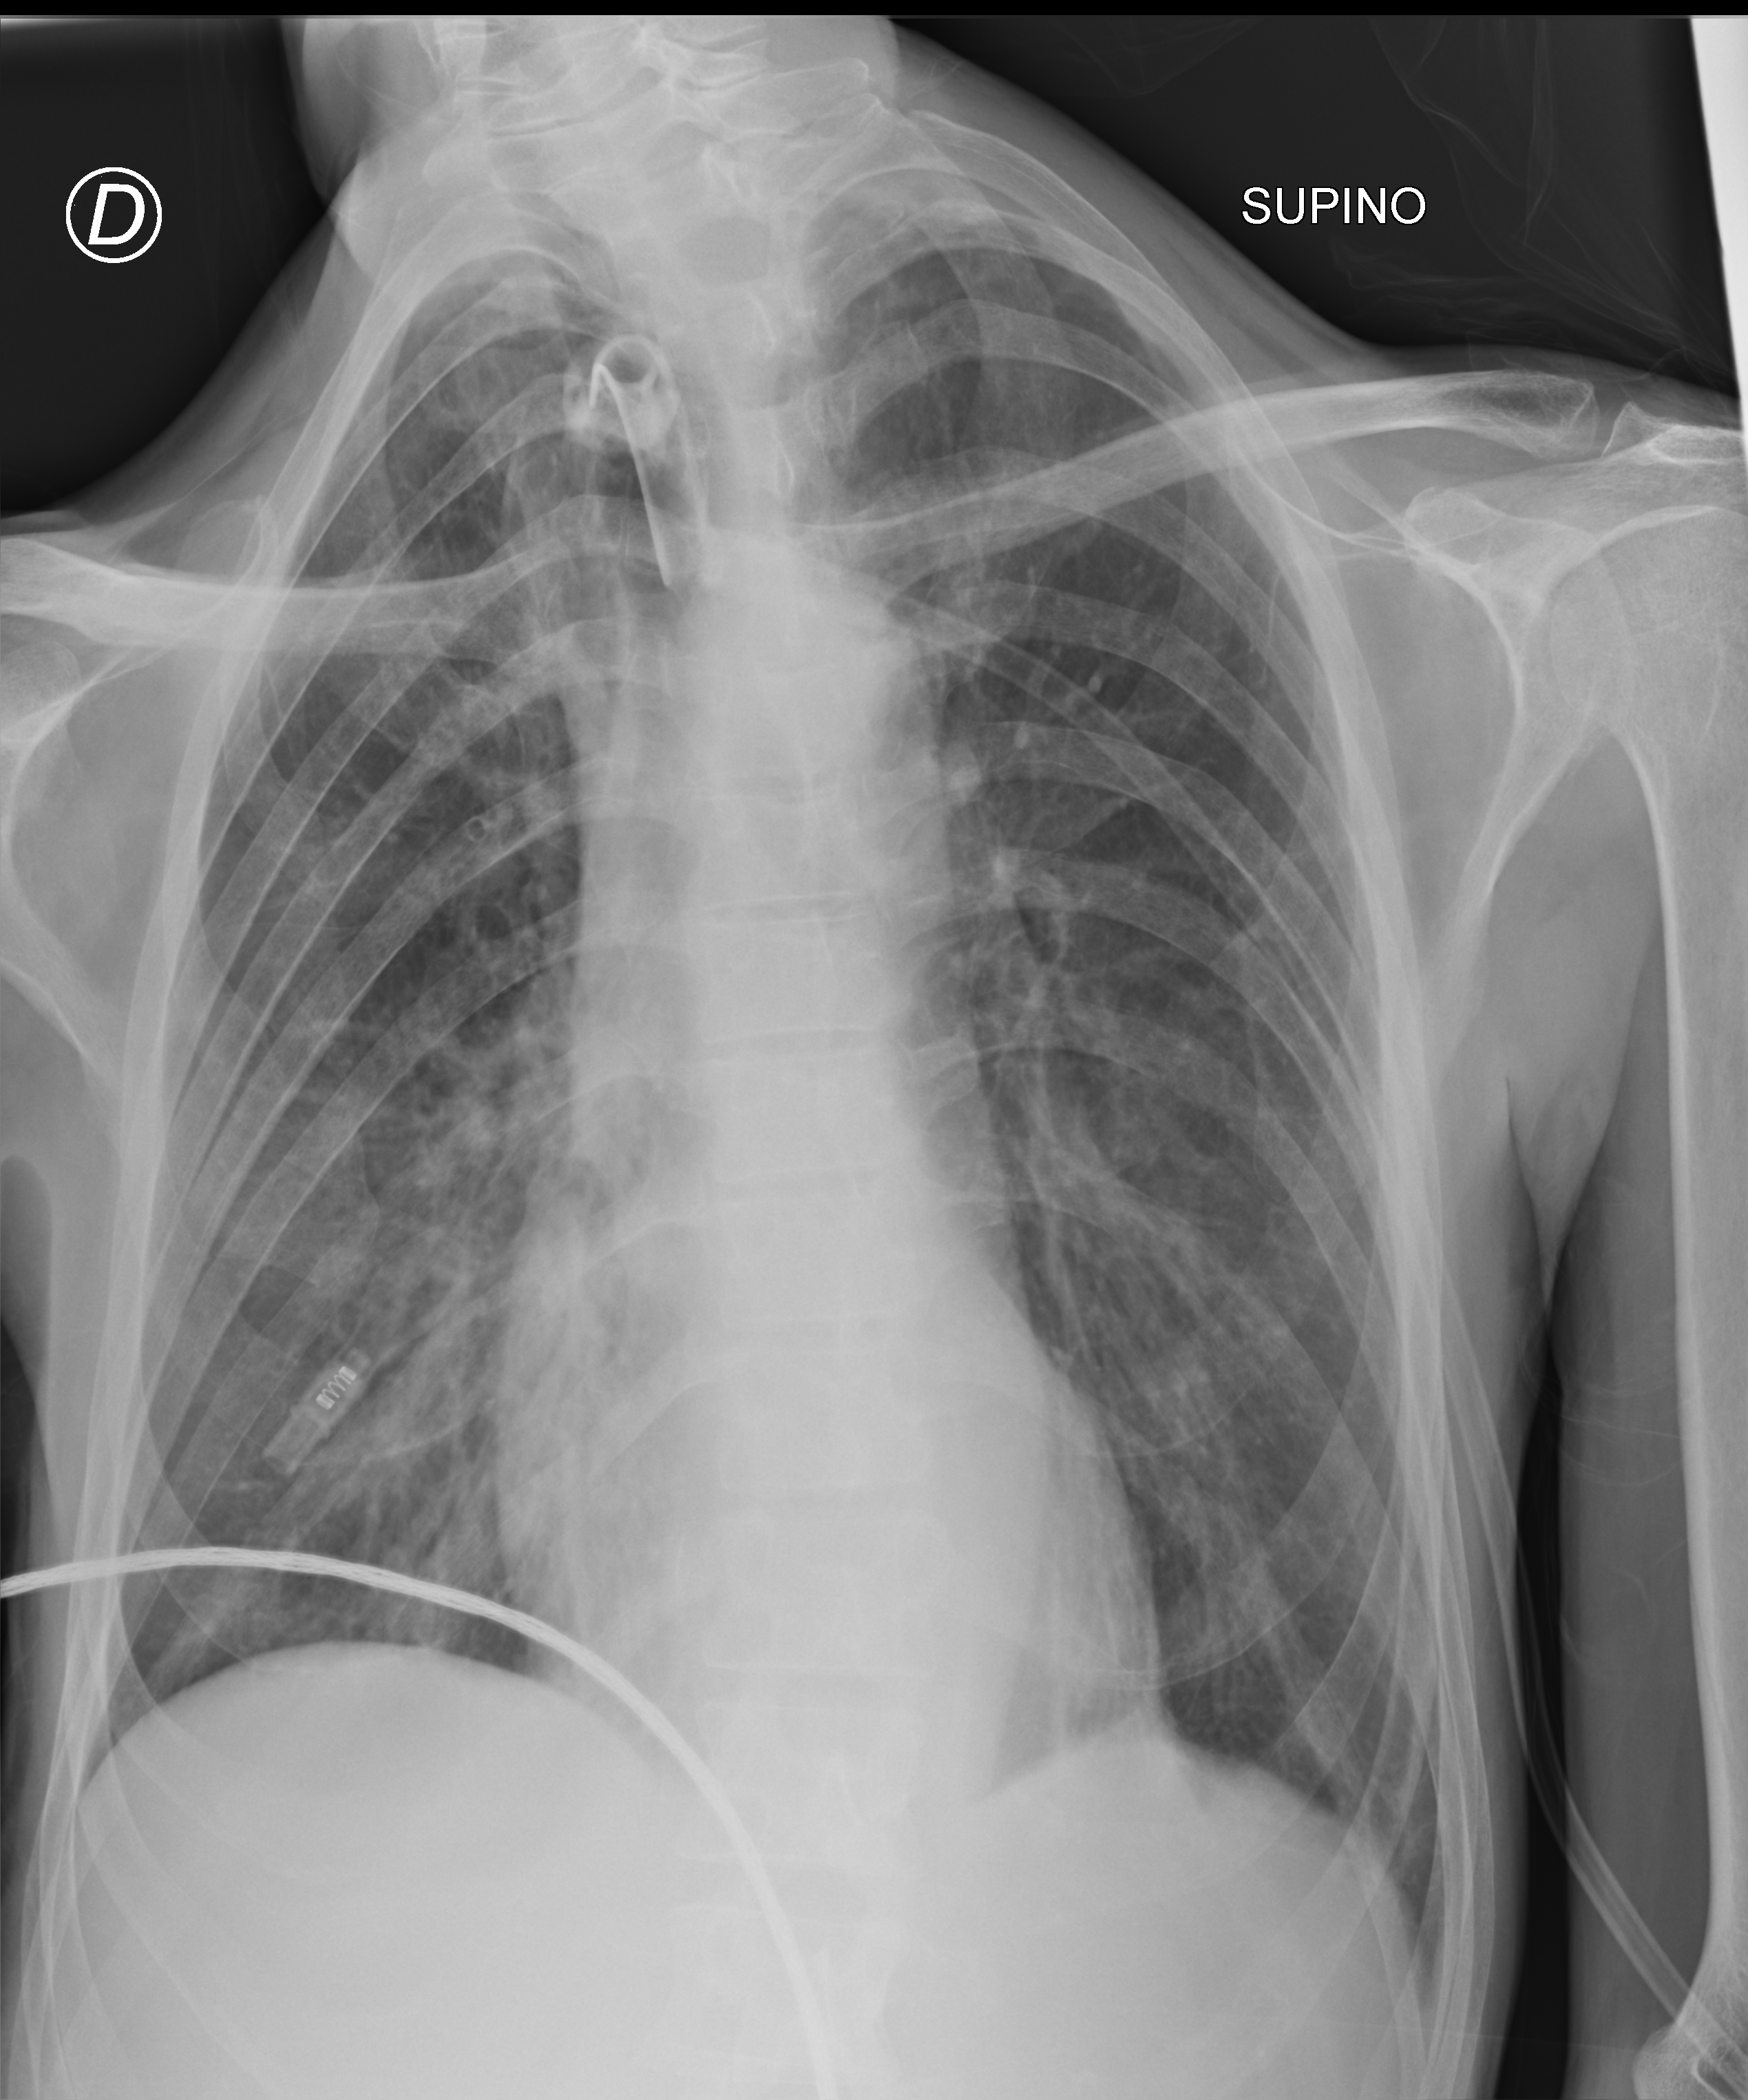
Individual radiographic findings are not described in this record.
Examination: chest radiograph, single AP view.
LABORATORY (SARS-CoV-2, nasopharyngeal swab):
Negative.
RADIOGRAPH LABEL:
Abnormal finding present.